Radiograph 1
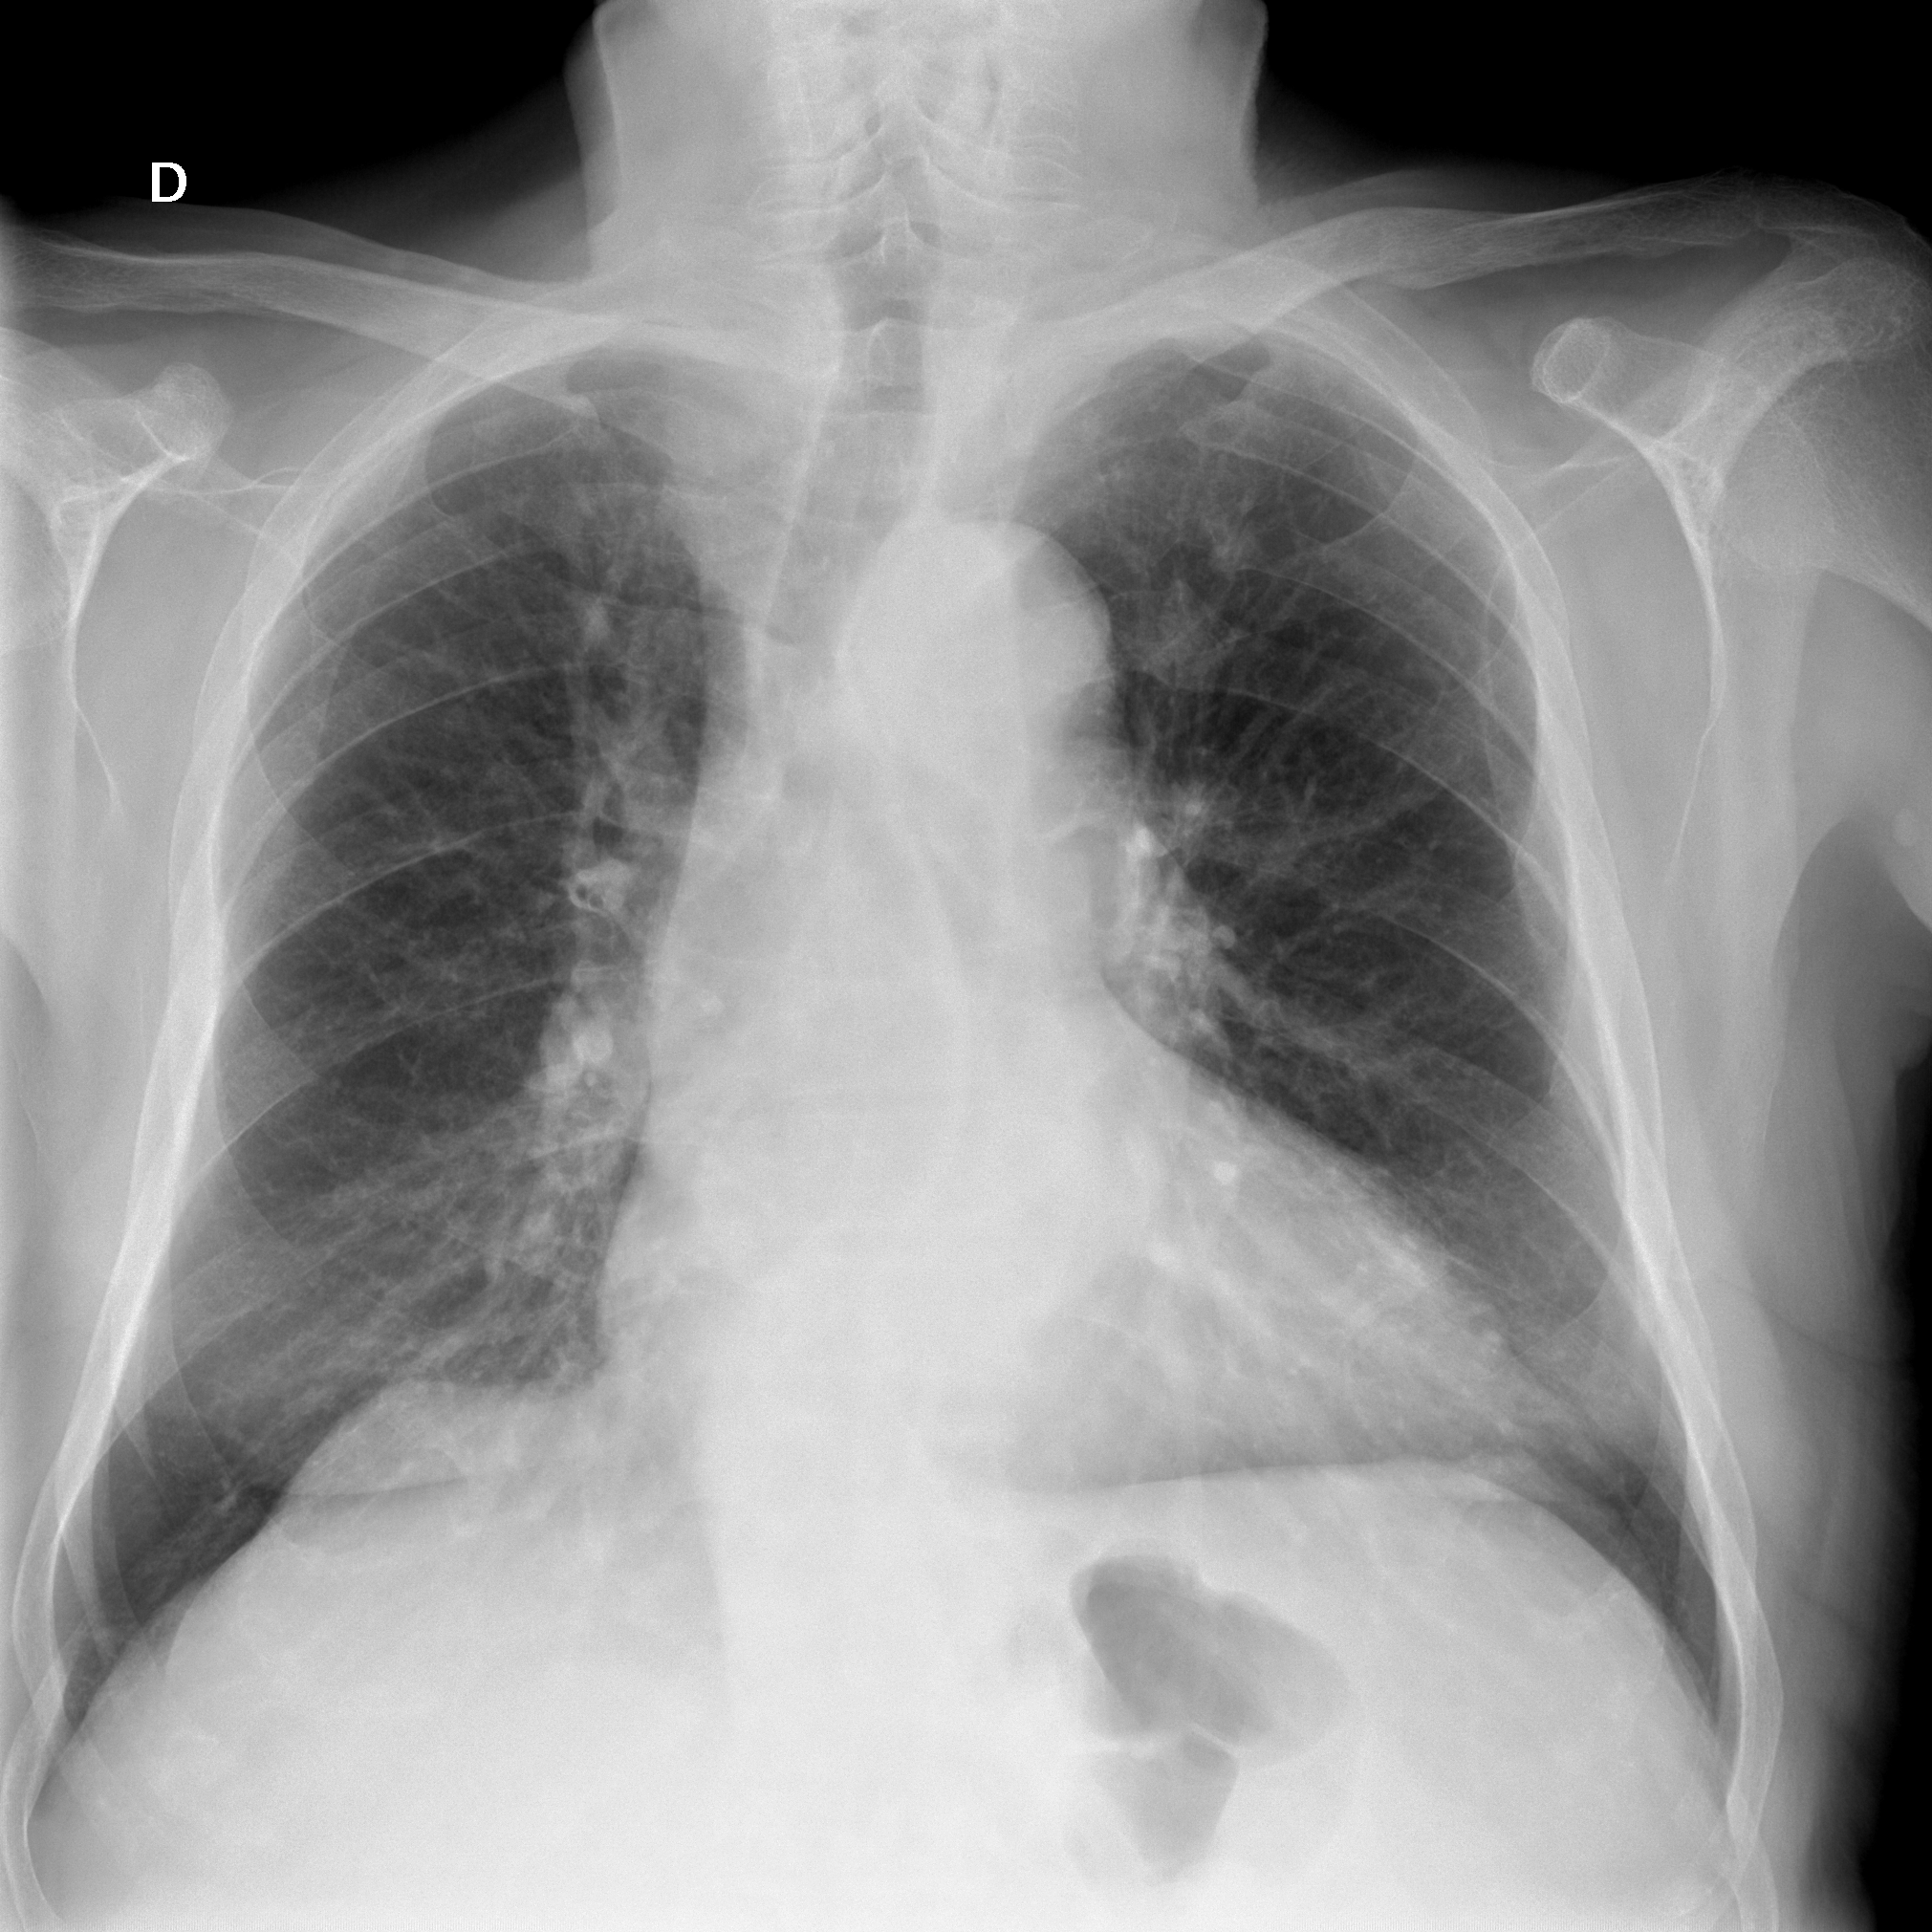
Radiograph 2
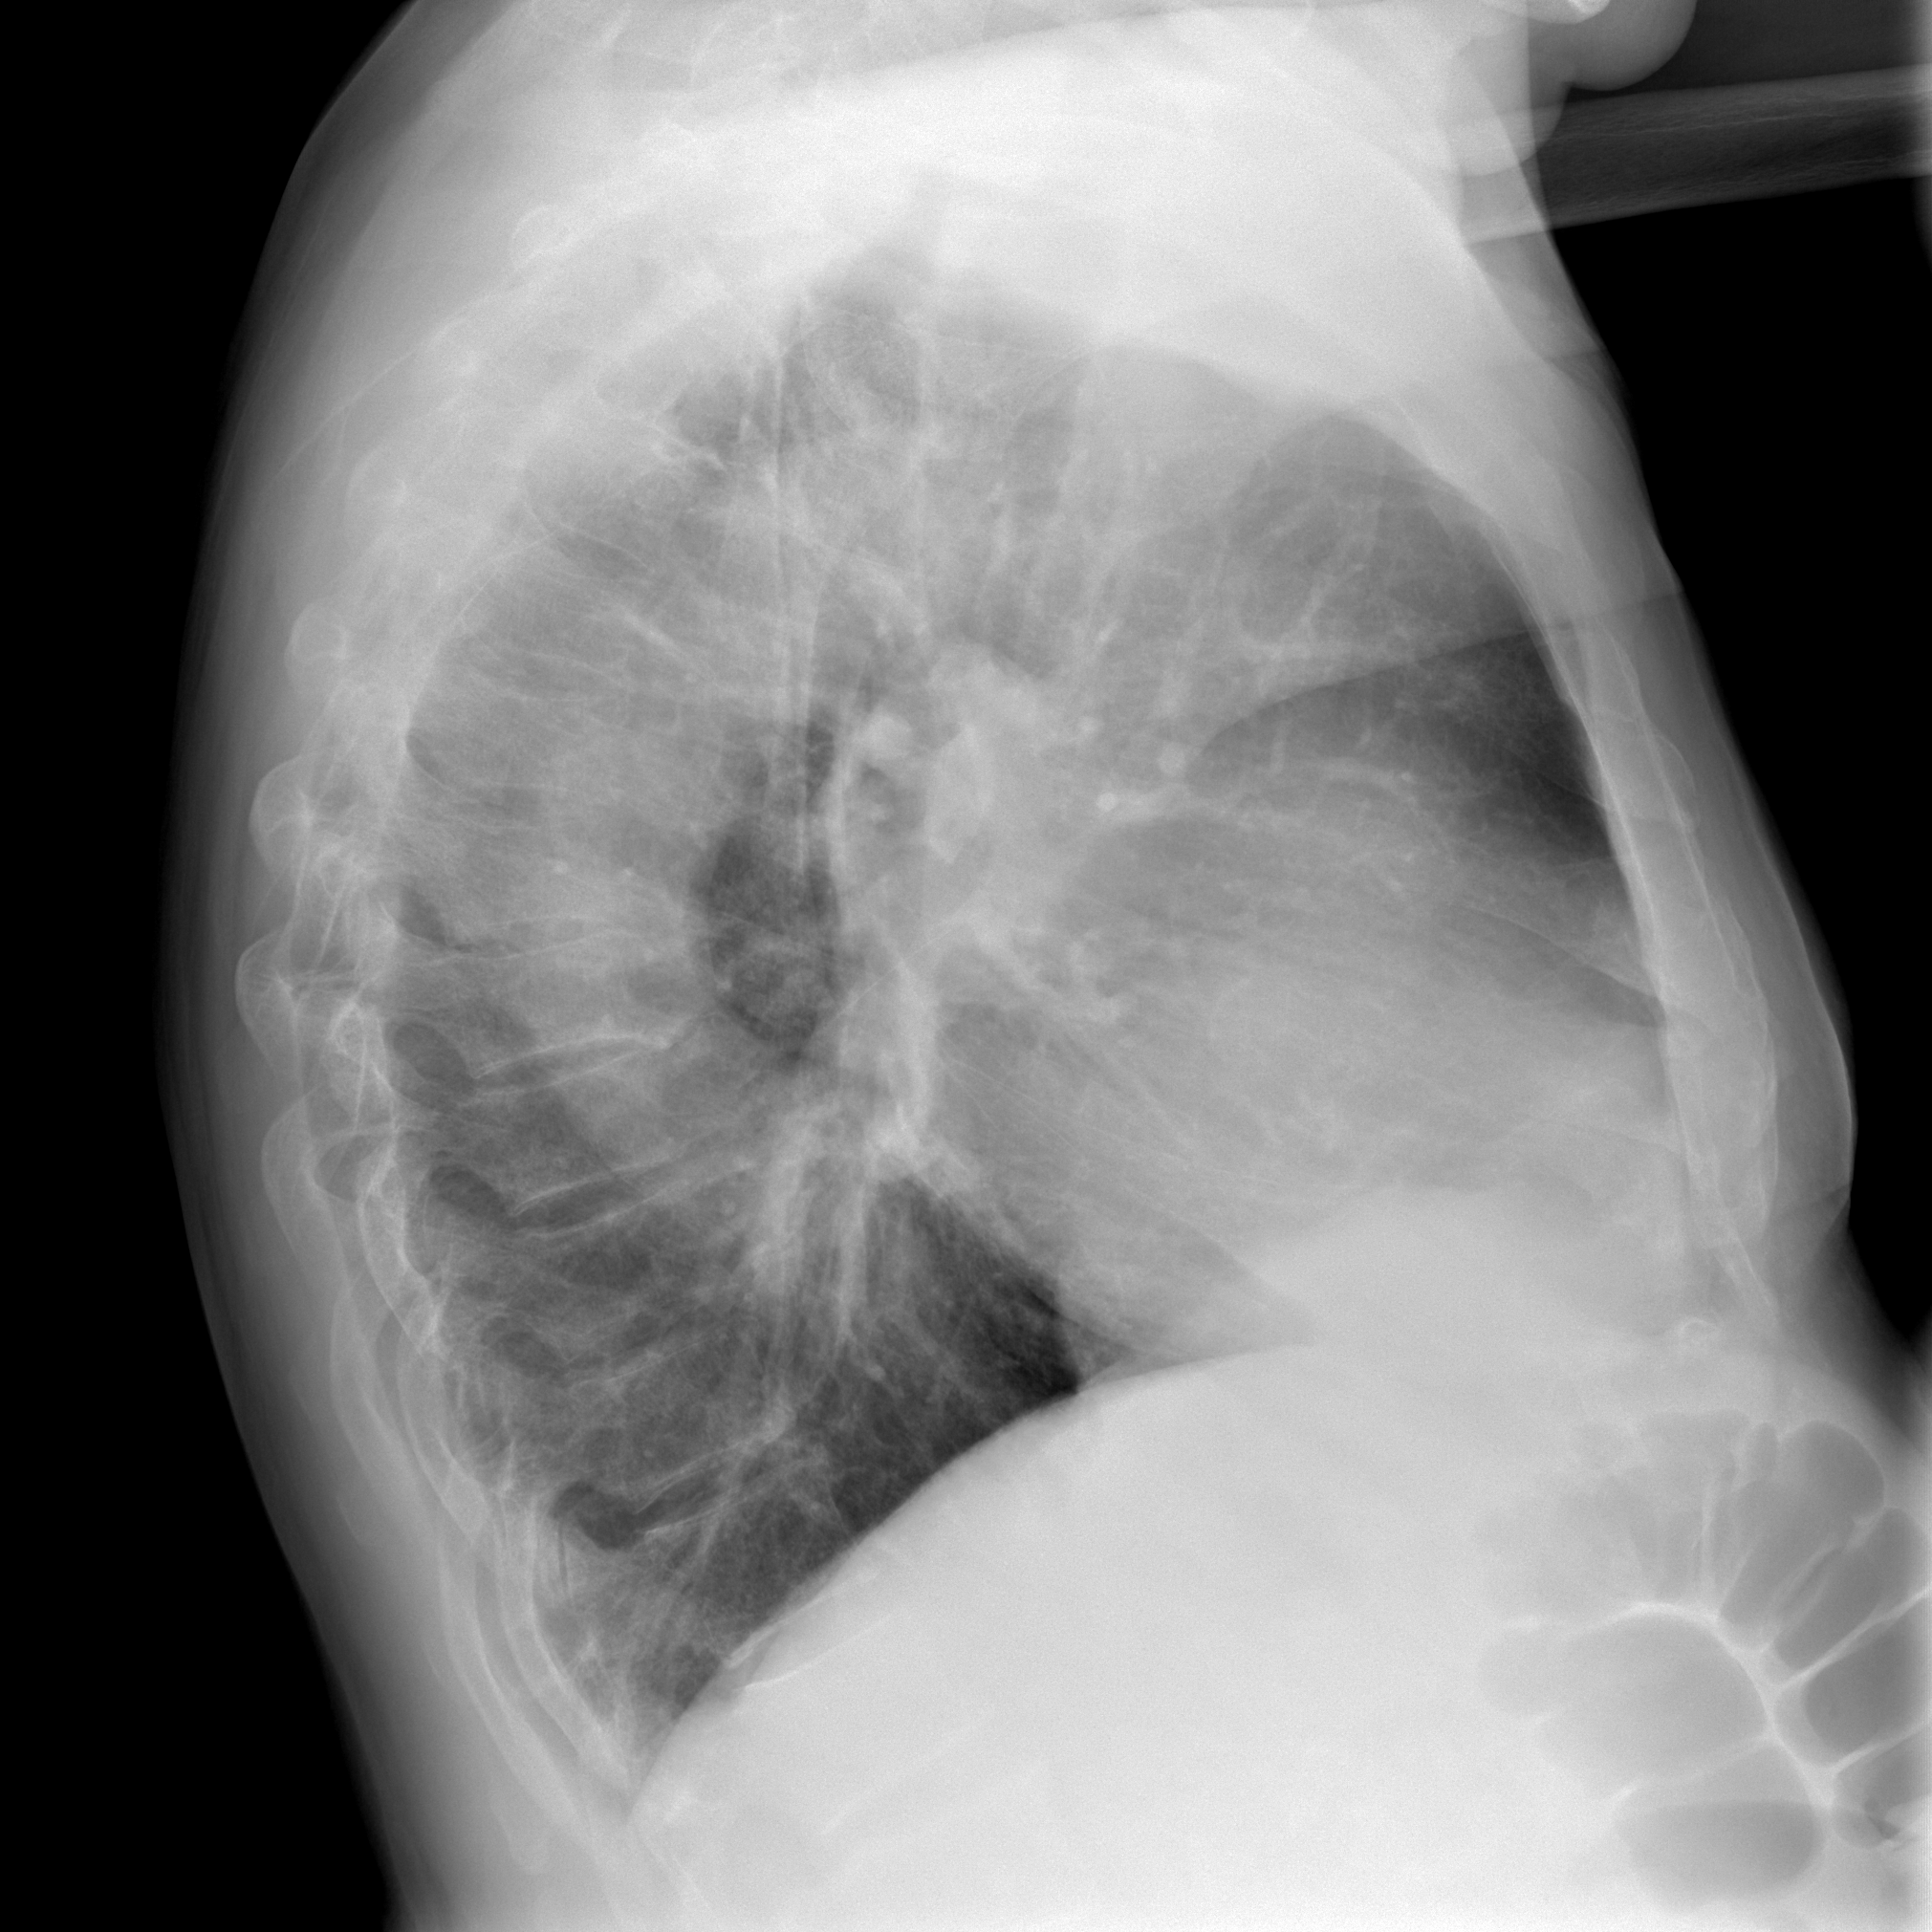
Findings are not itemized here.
{
  "exam": "CXR",
  "projection": "PA (Radiograph 1), lateral (Radiograph 2)",
  "covid19_swab": "negative",
  "recorded_assessment": "no apparent lung pathology"
}